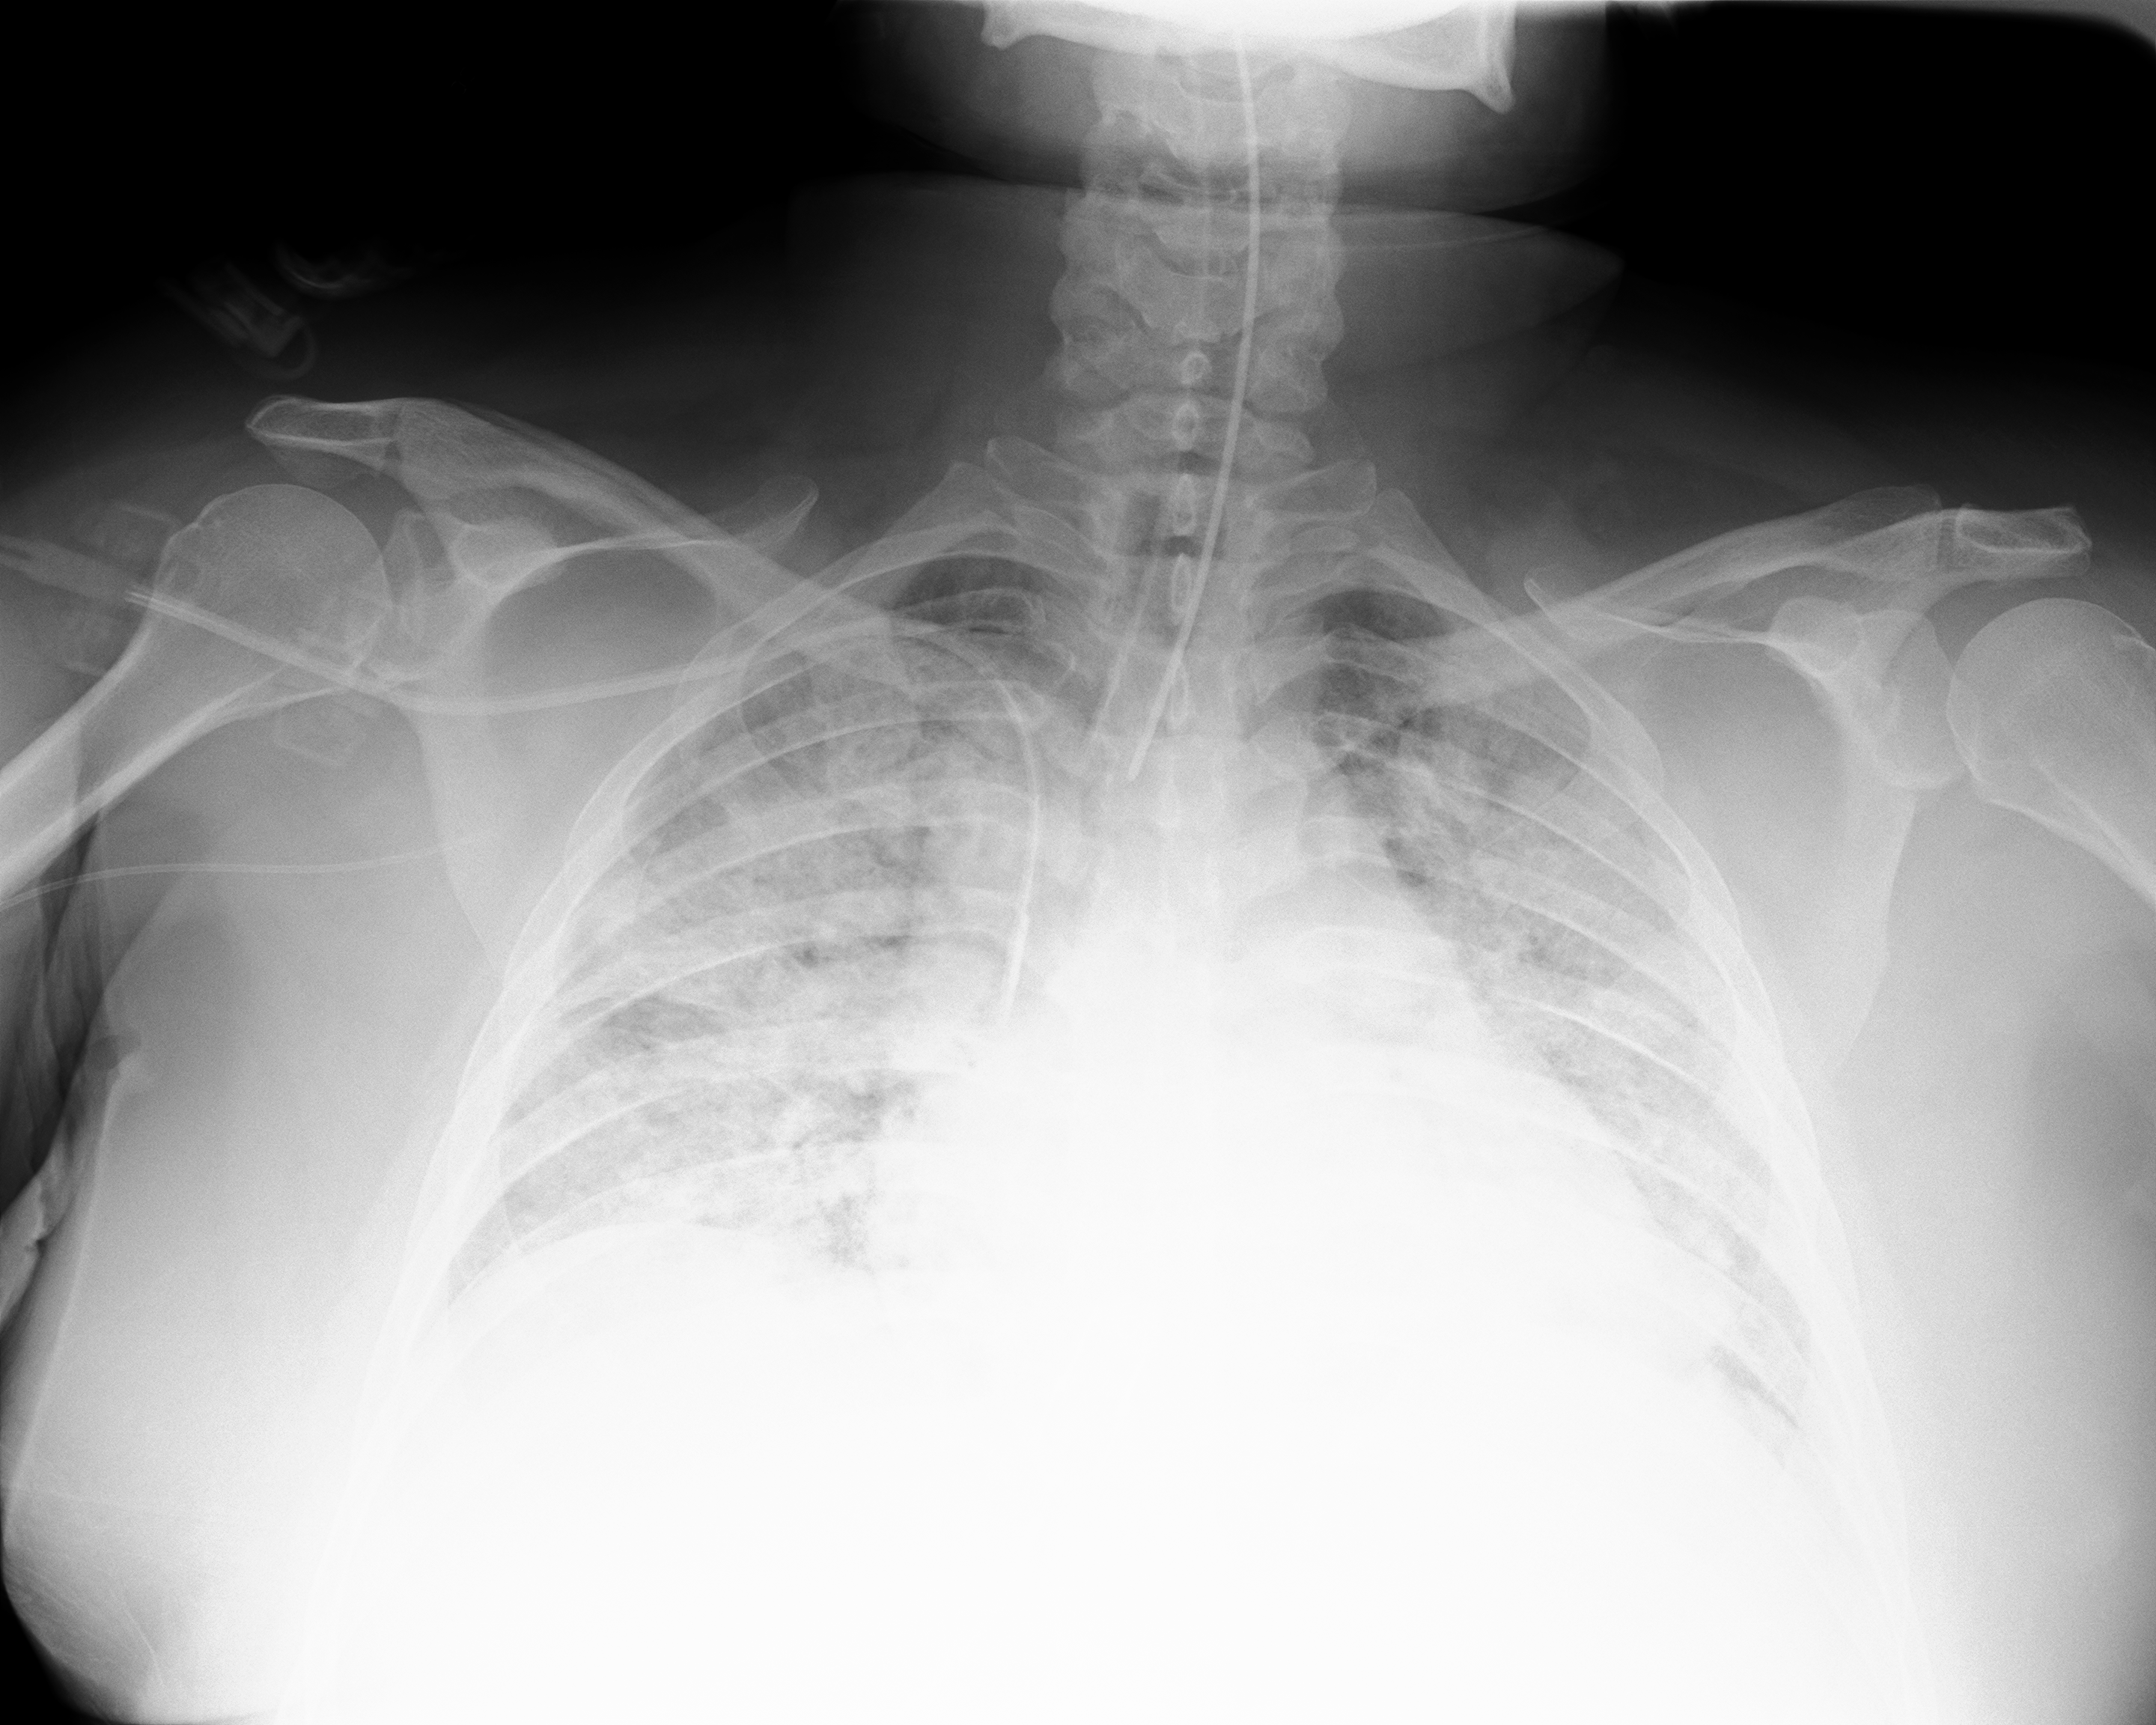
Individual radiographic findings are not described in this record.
Examination: chest radiograph.
COVID-19 swab result:
Positive.